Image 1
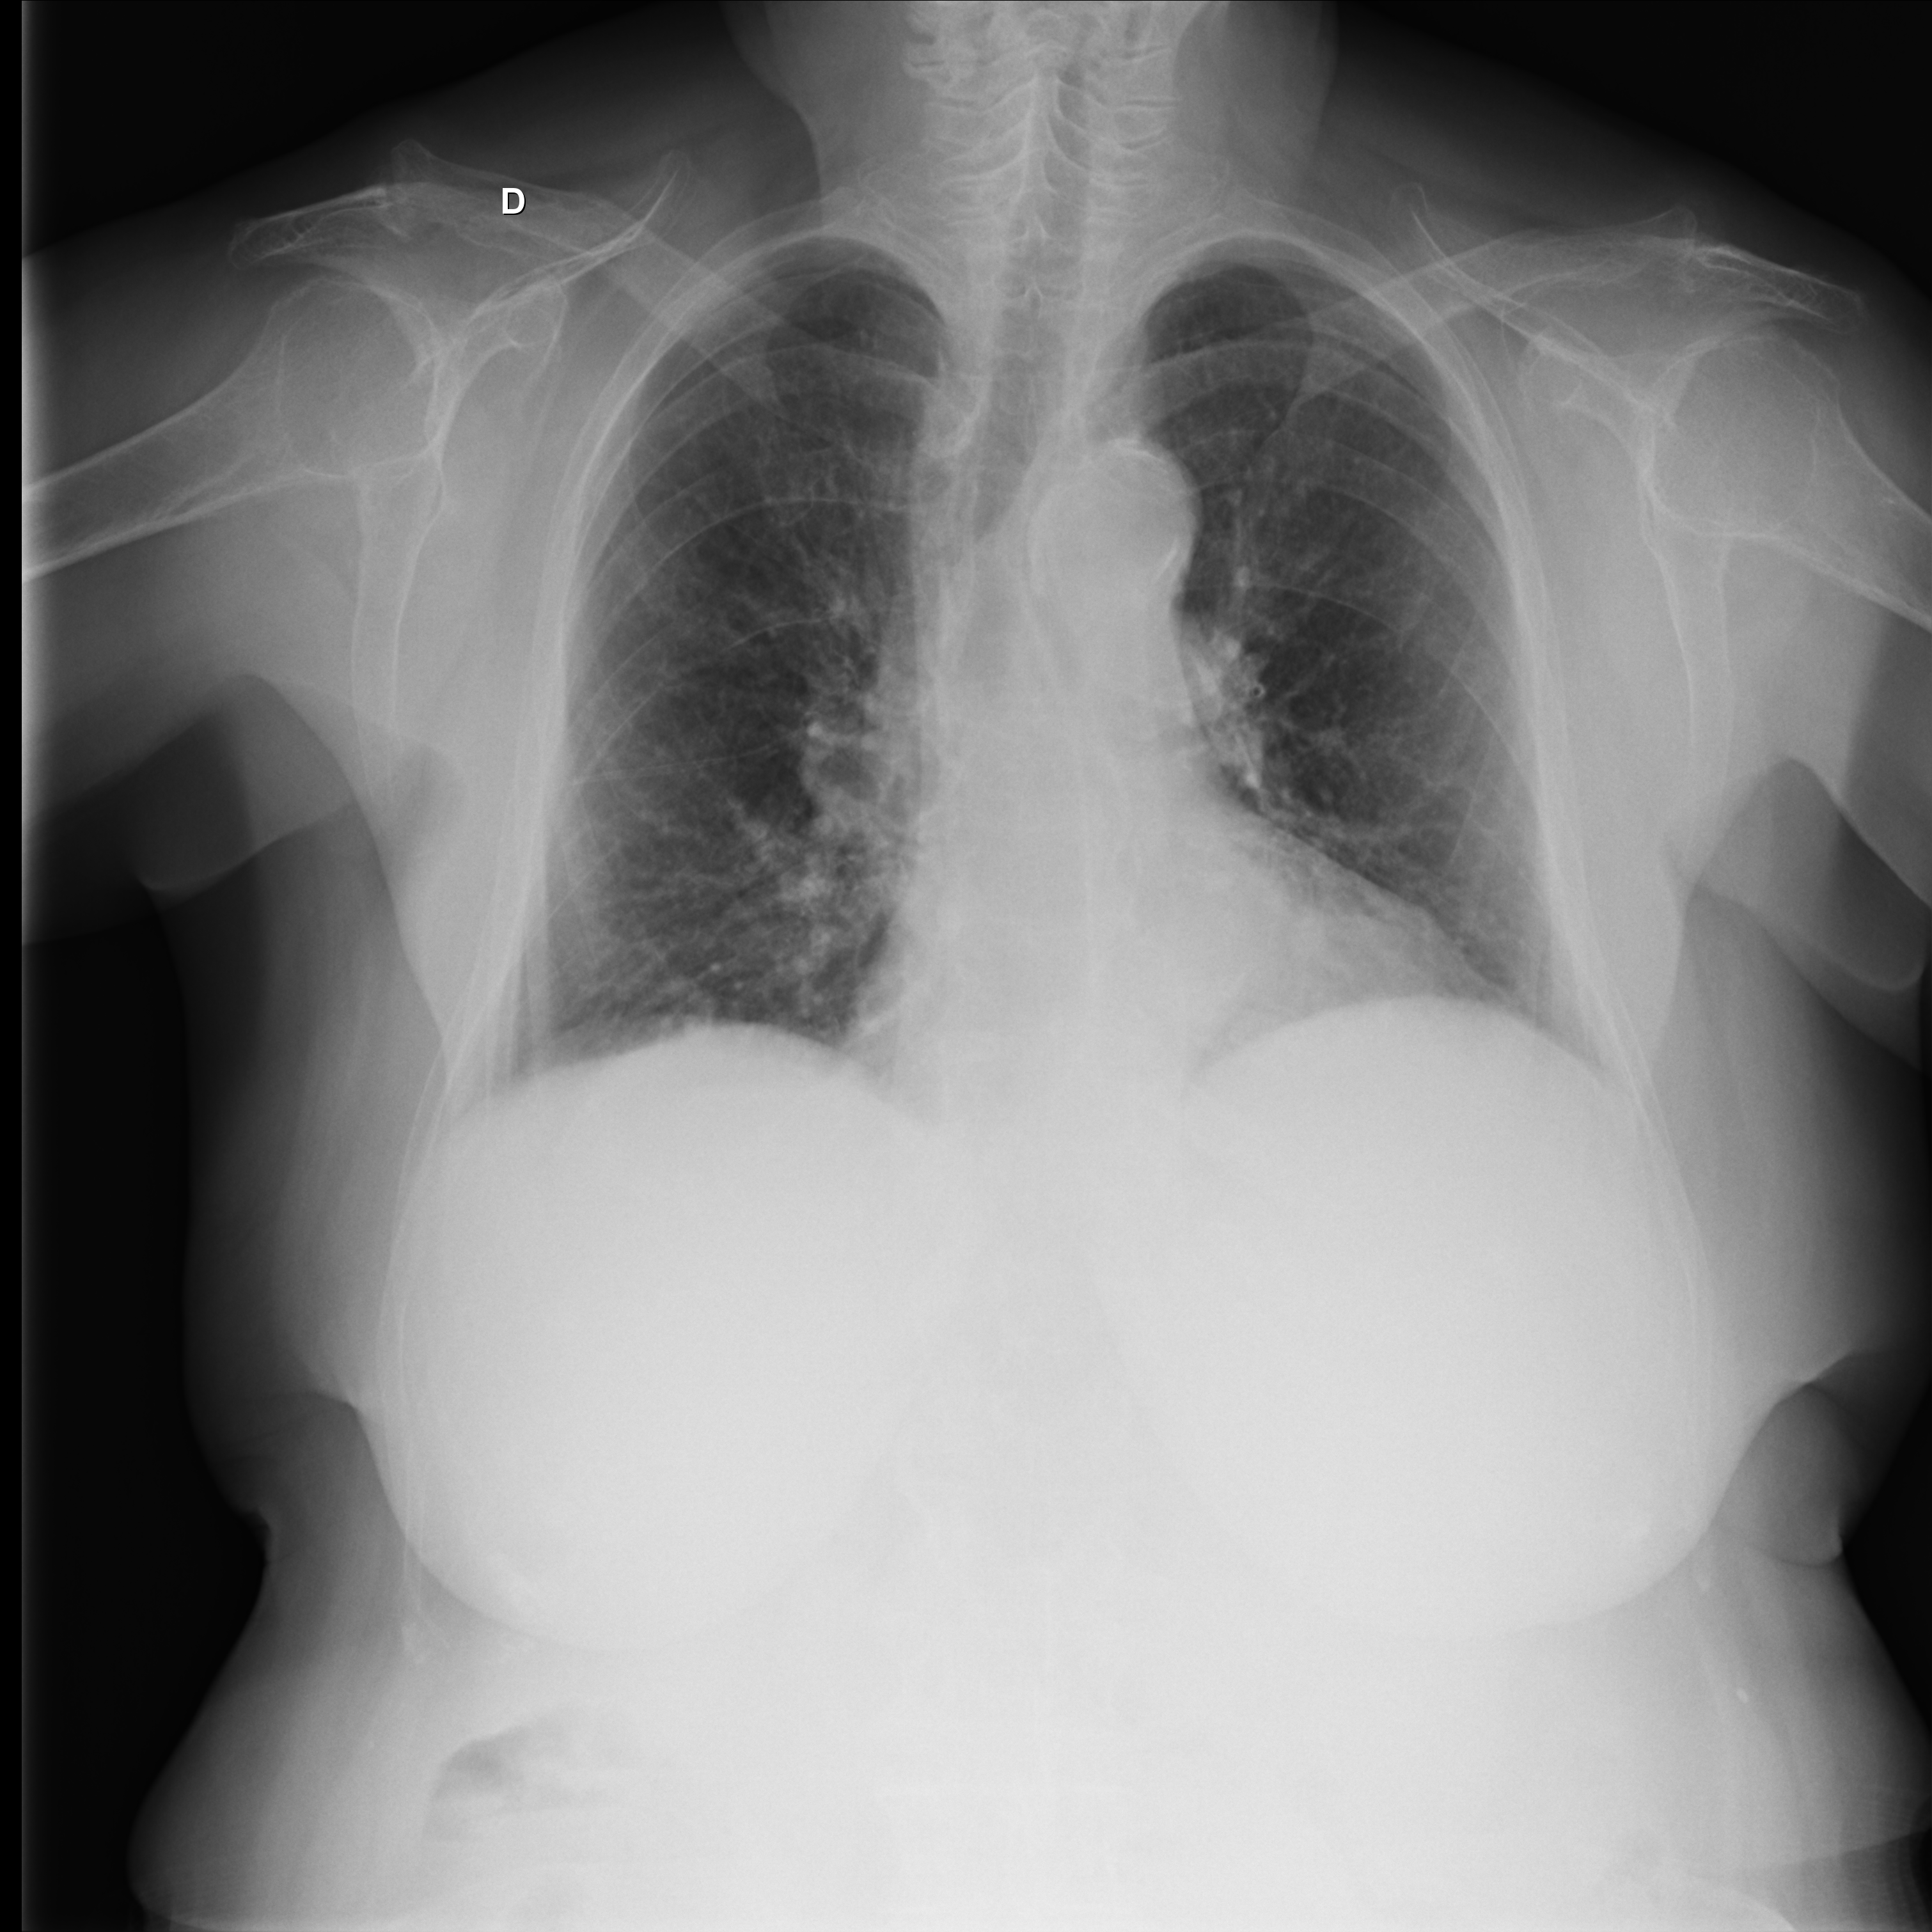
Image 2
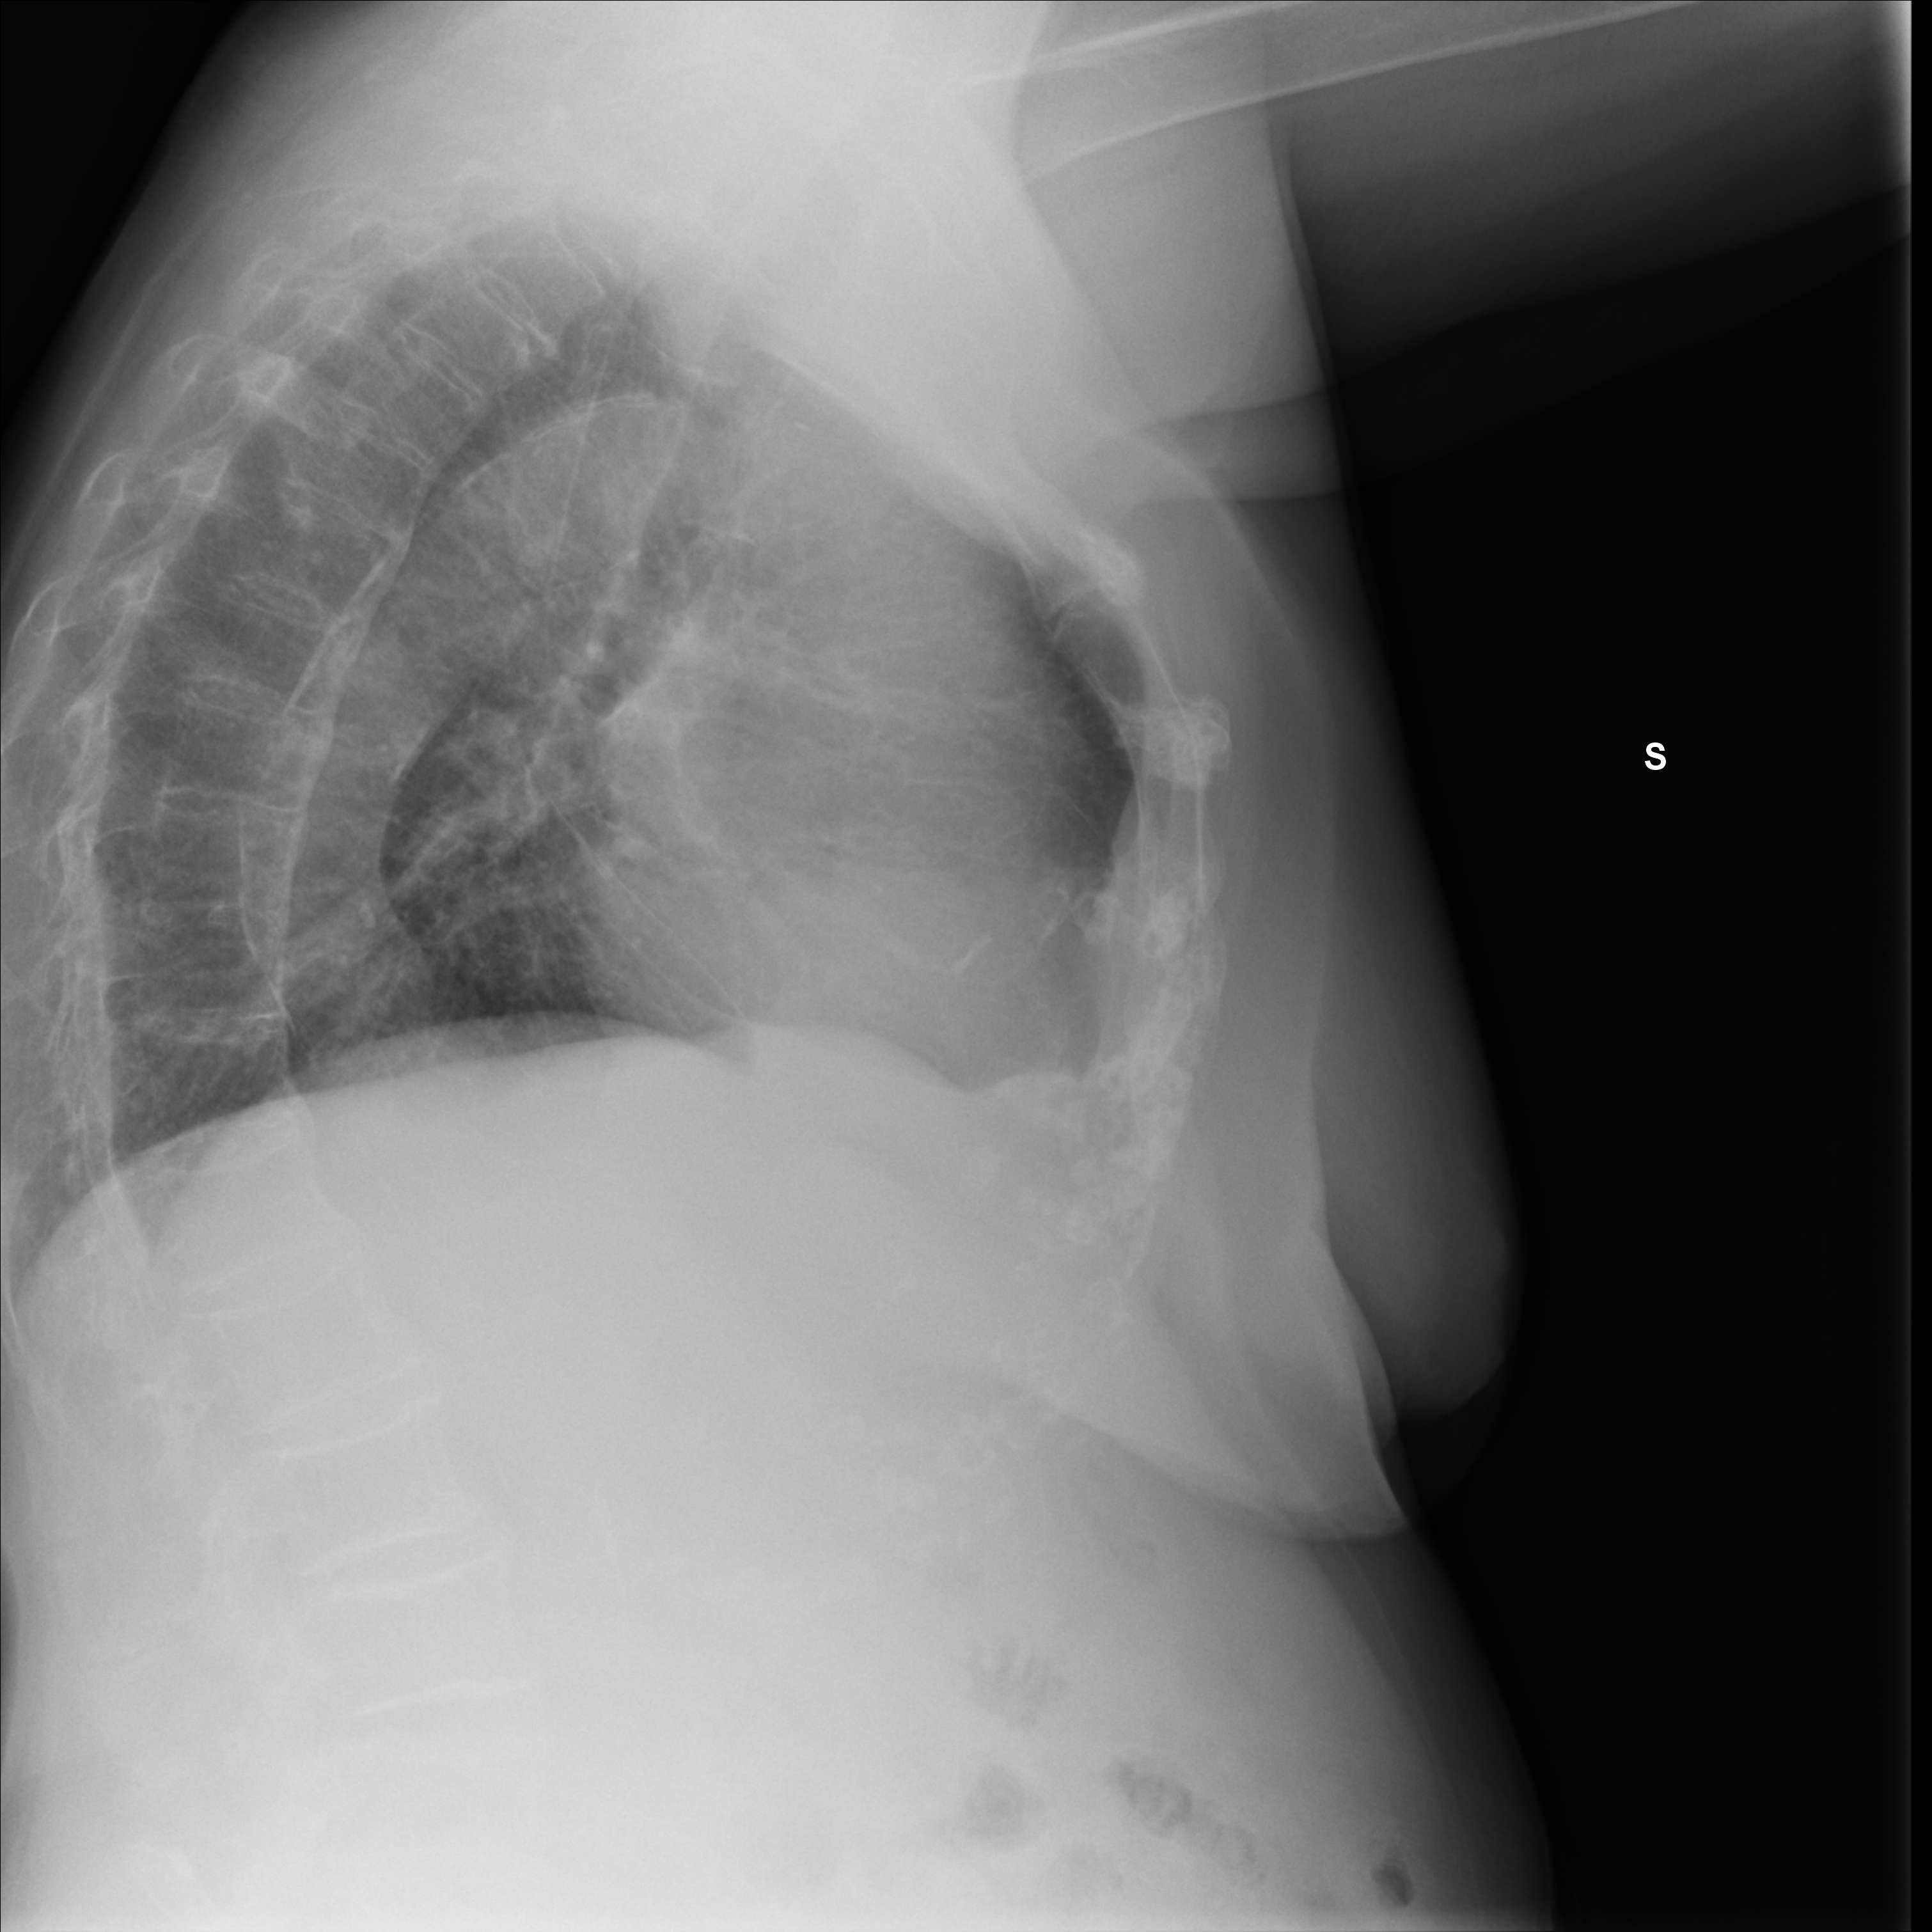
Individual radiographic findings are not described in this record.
Chest radiographs from one examination: PA (Image 1), lateral (Image 2).
A nasopharyngeal swab did not detect SARS-CoV-2 in this patient.
No apparent lung abnormality was recorded.